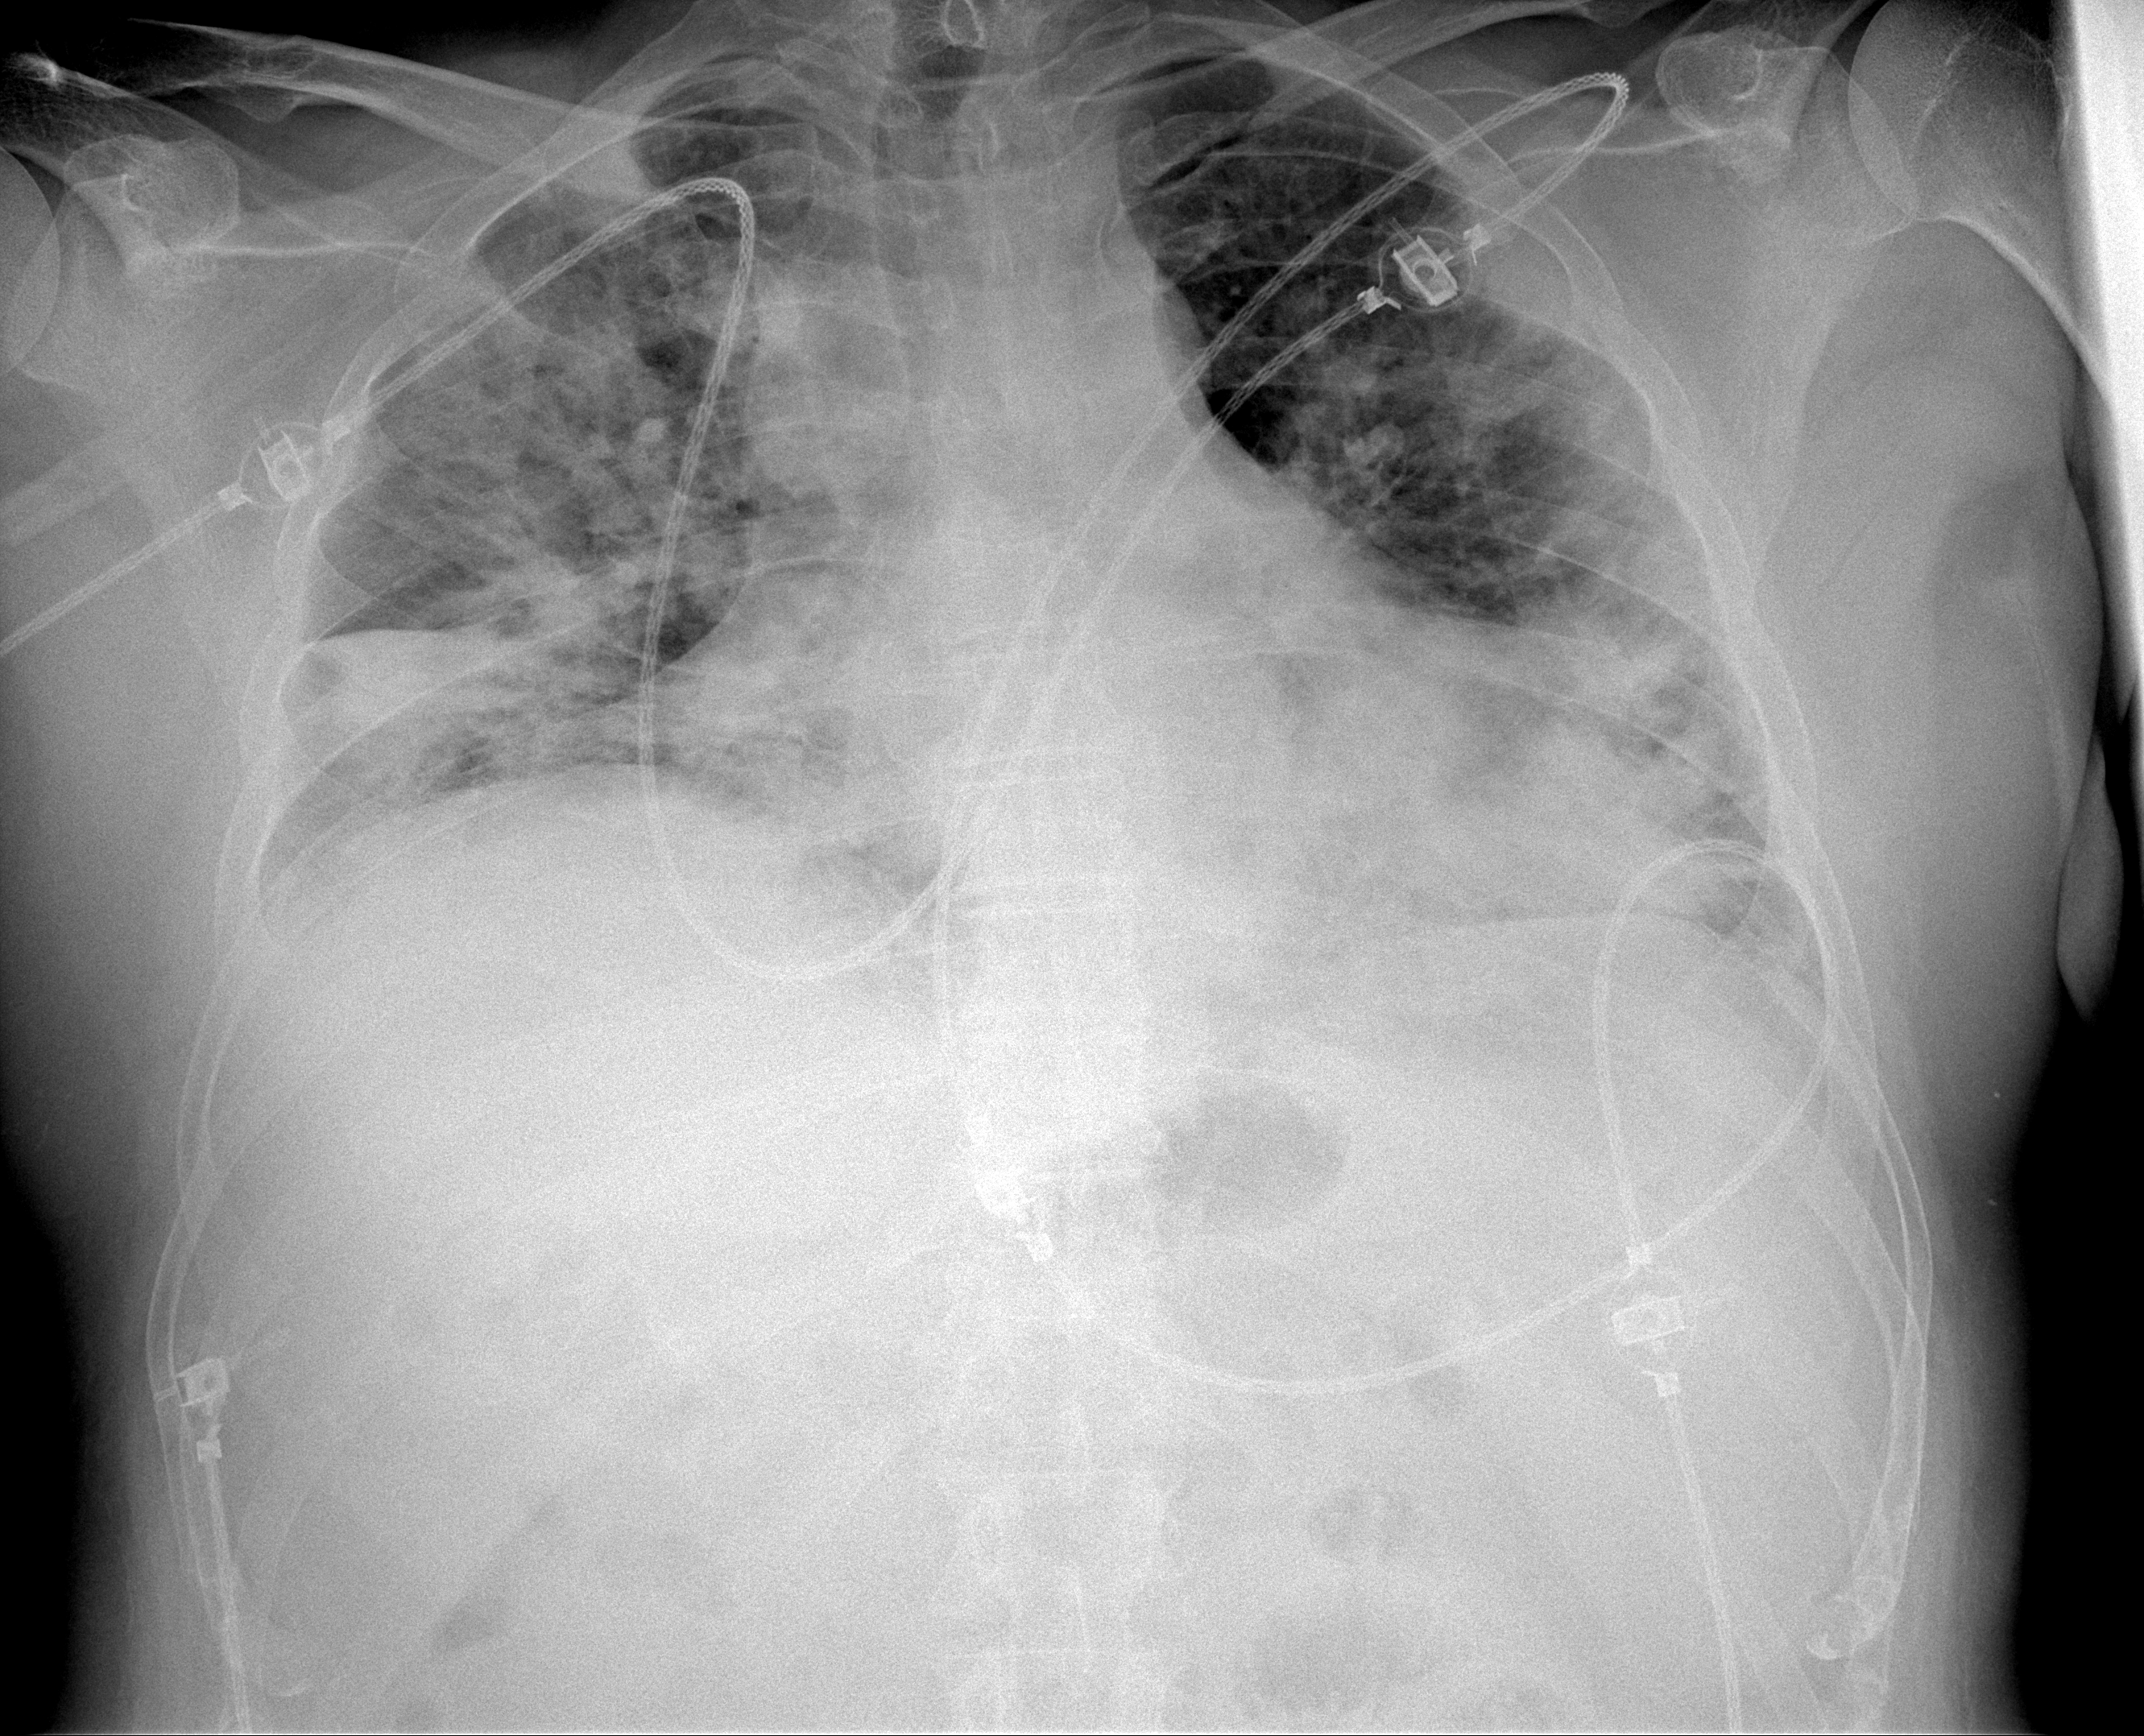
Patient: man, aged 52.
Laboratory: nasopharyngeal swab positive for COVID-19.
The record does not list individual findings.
Chest X-ray, AP projection.
A radiological abnormality was recorded on review by radiologists.